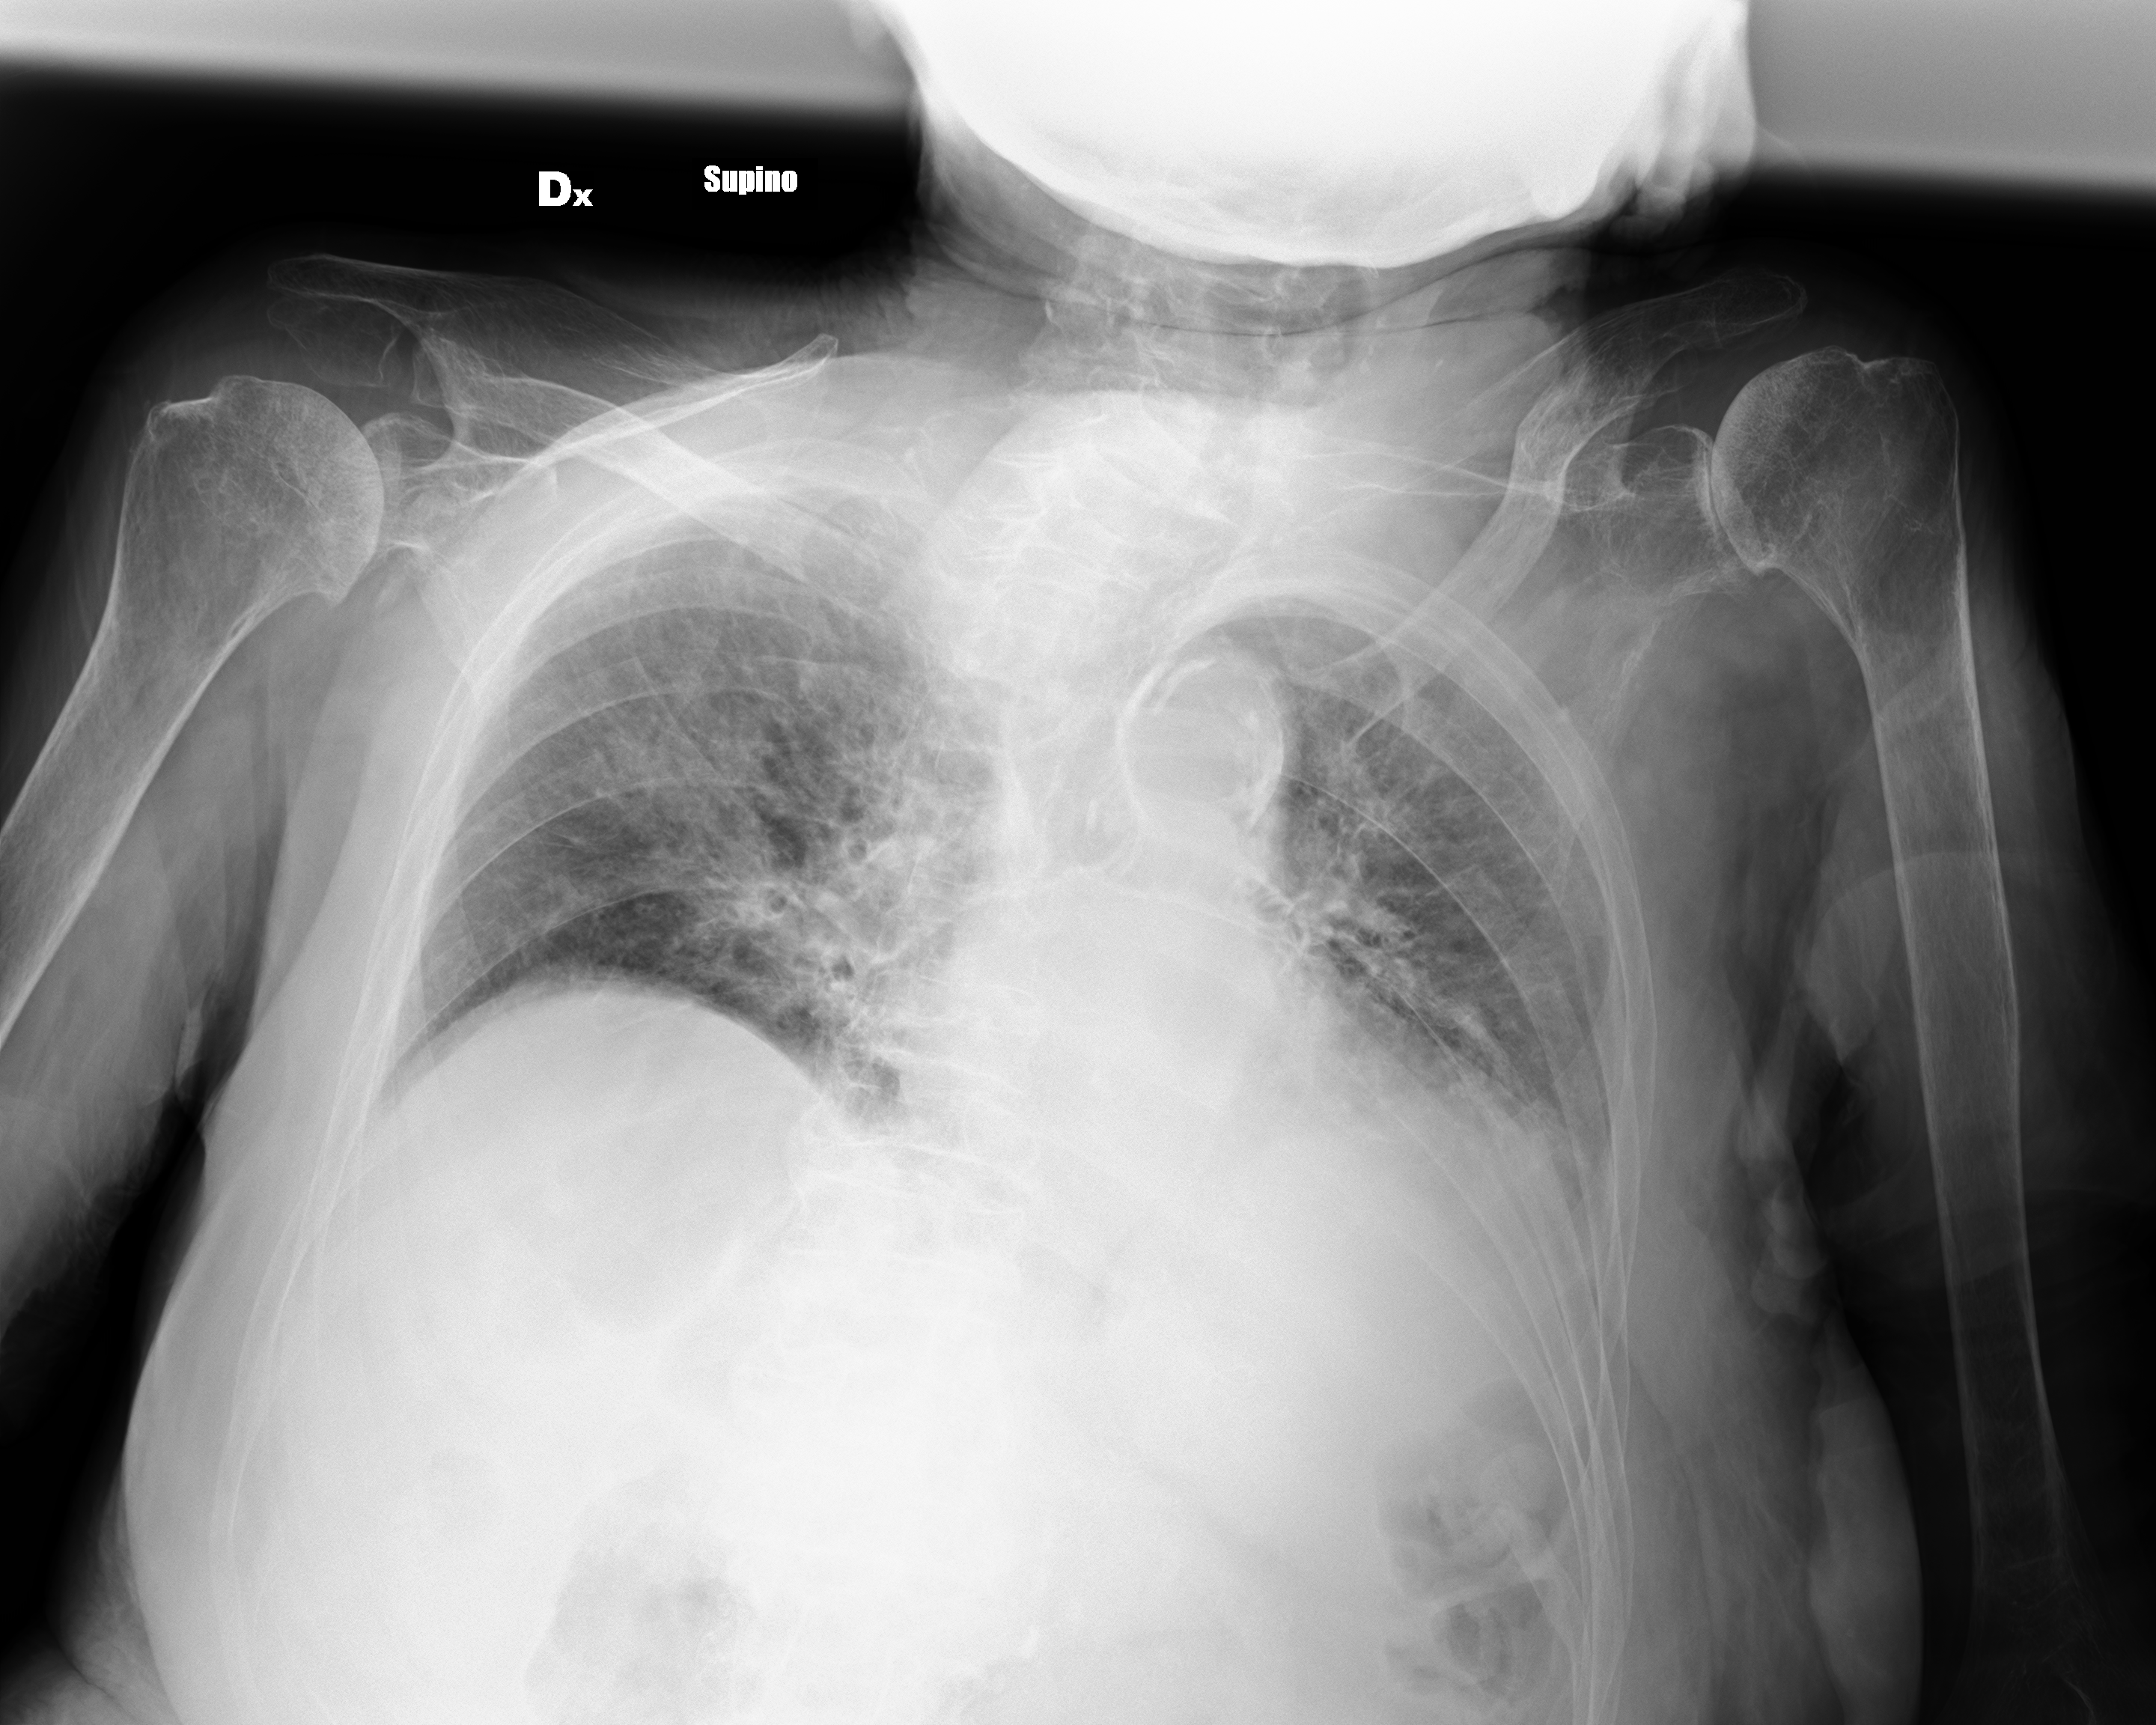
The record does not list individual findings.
Chest X-ray (CXR).
A nasopharyngeal swab confirmed SARS-CoV-2 infection in this patient.